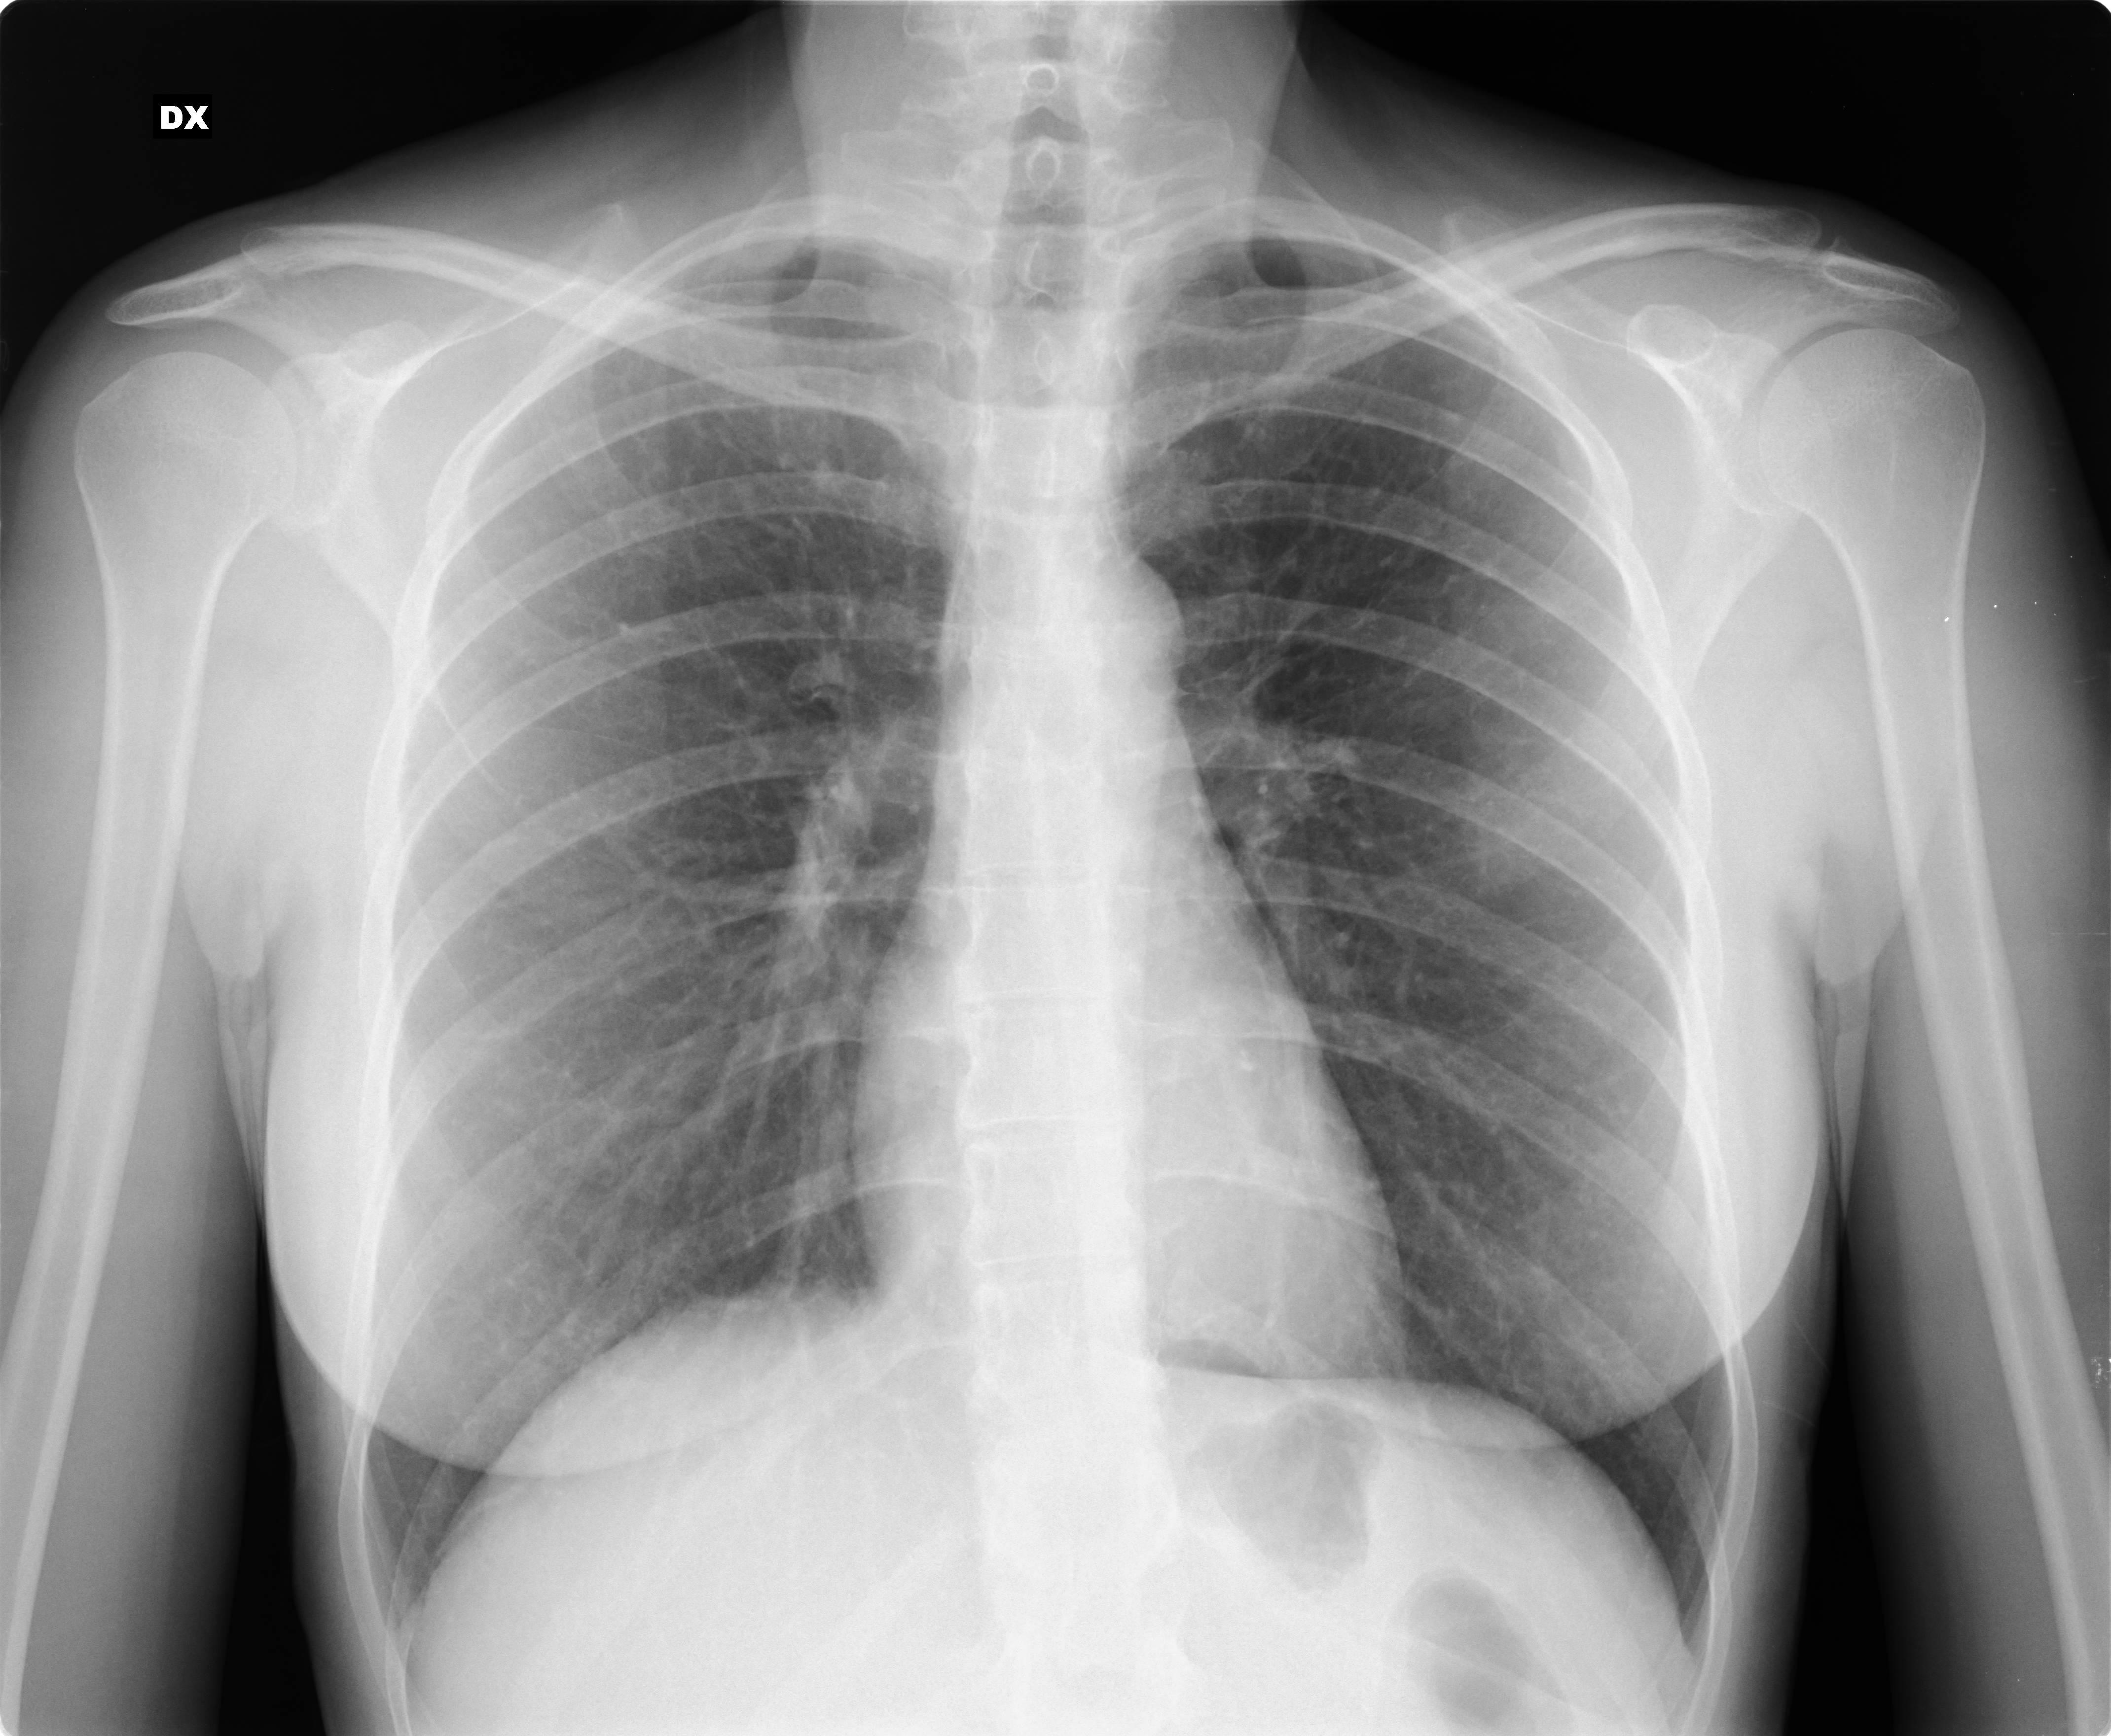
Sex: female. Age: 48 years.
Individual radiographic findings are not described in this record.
Chest radiograph.
A nasopharyngeal swab did not detect SARS-CoV-2 in this patient.
Radiologists classed the examination as showing no apparent lung pathology.